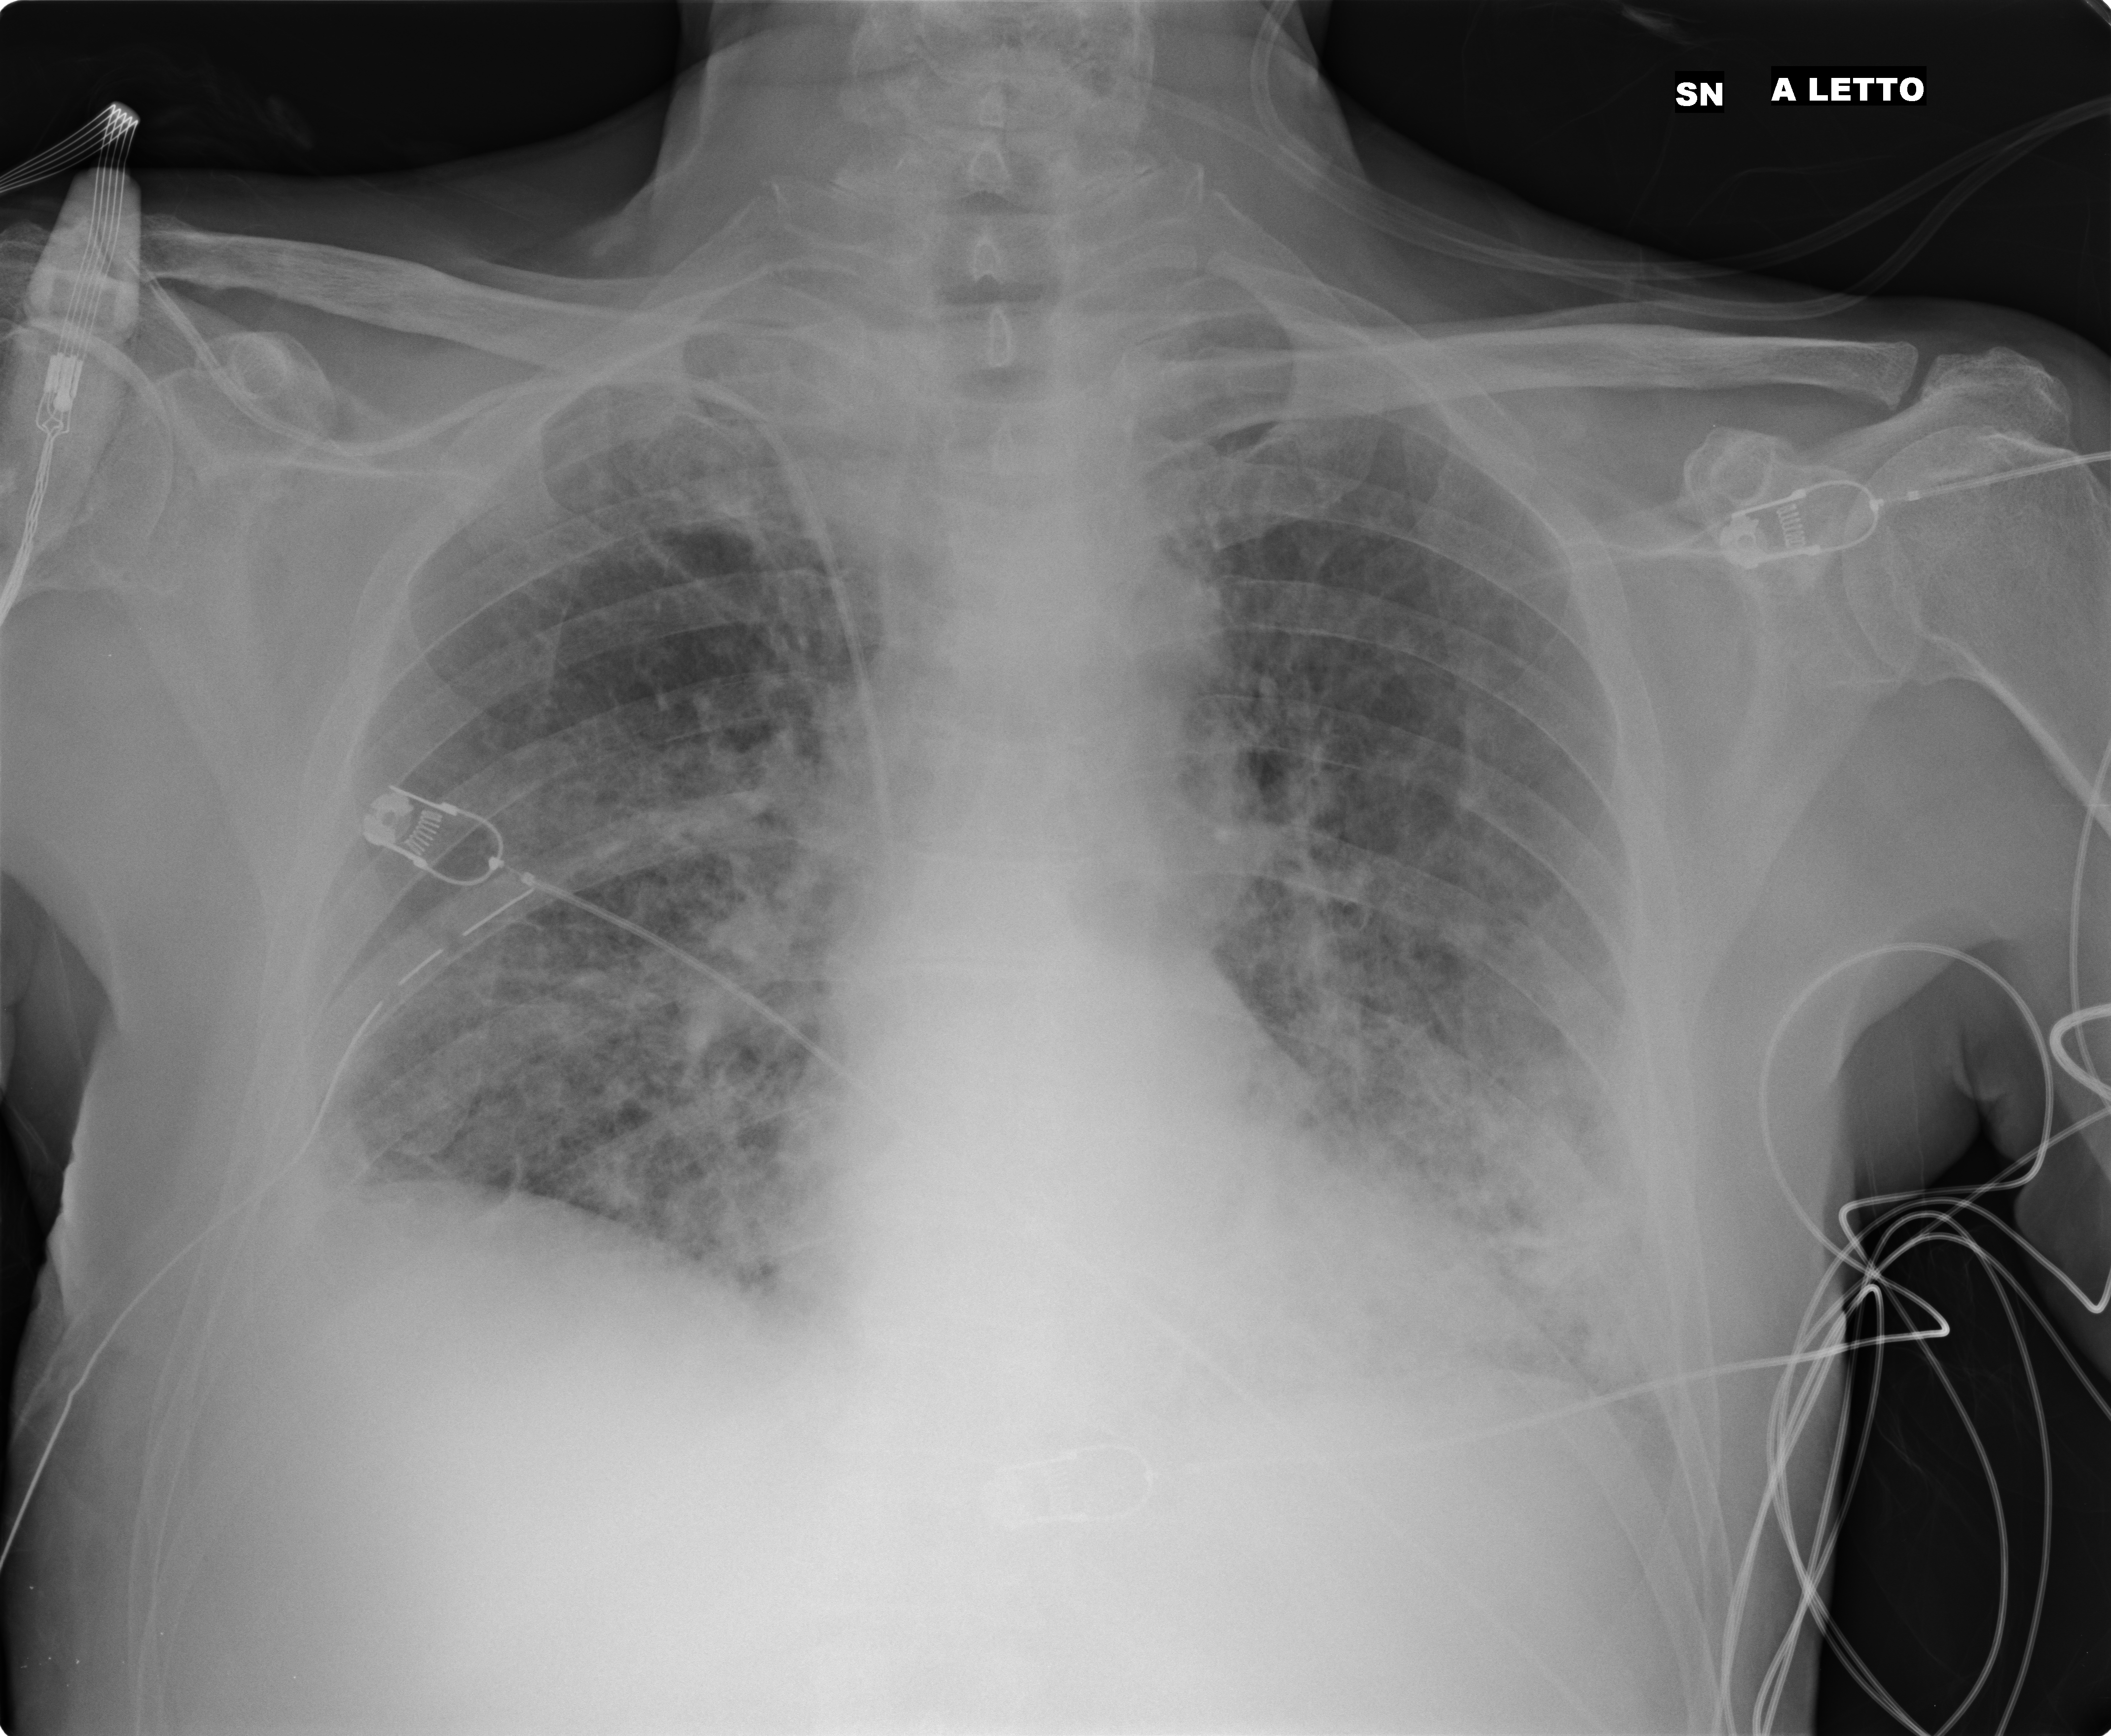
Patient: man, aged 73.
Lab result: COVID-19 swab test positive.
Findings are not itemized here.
Chest X-ray (CXR).
Radiologists recorded an abnormal finding.